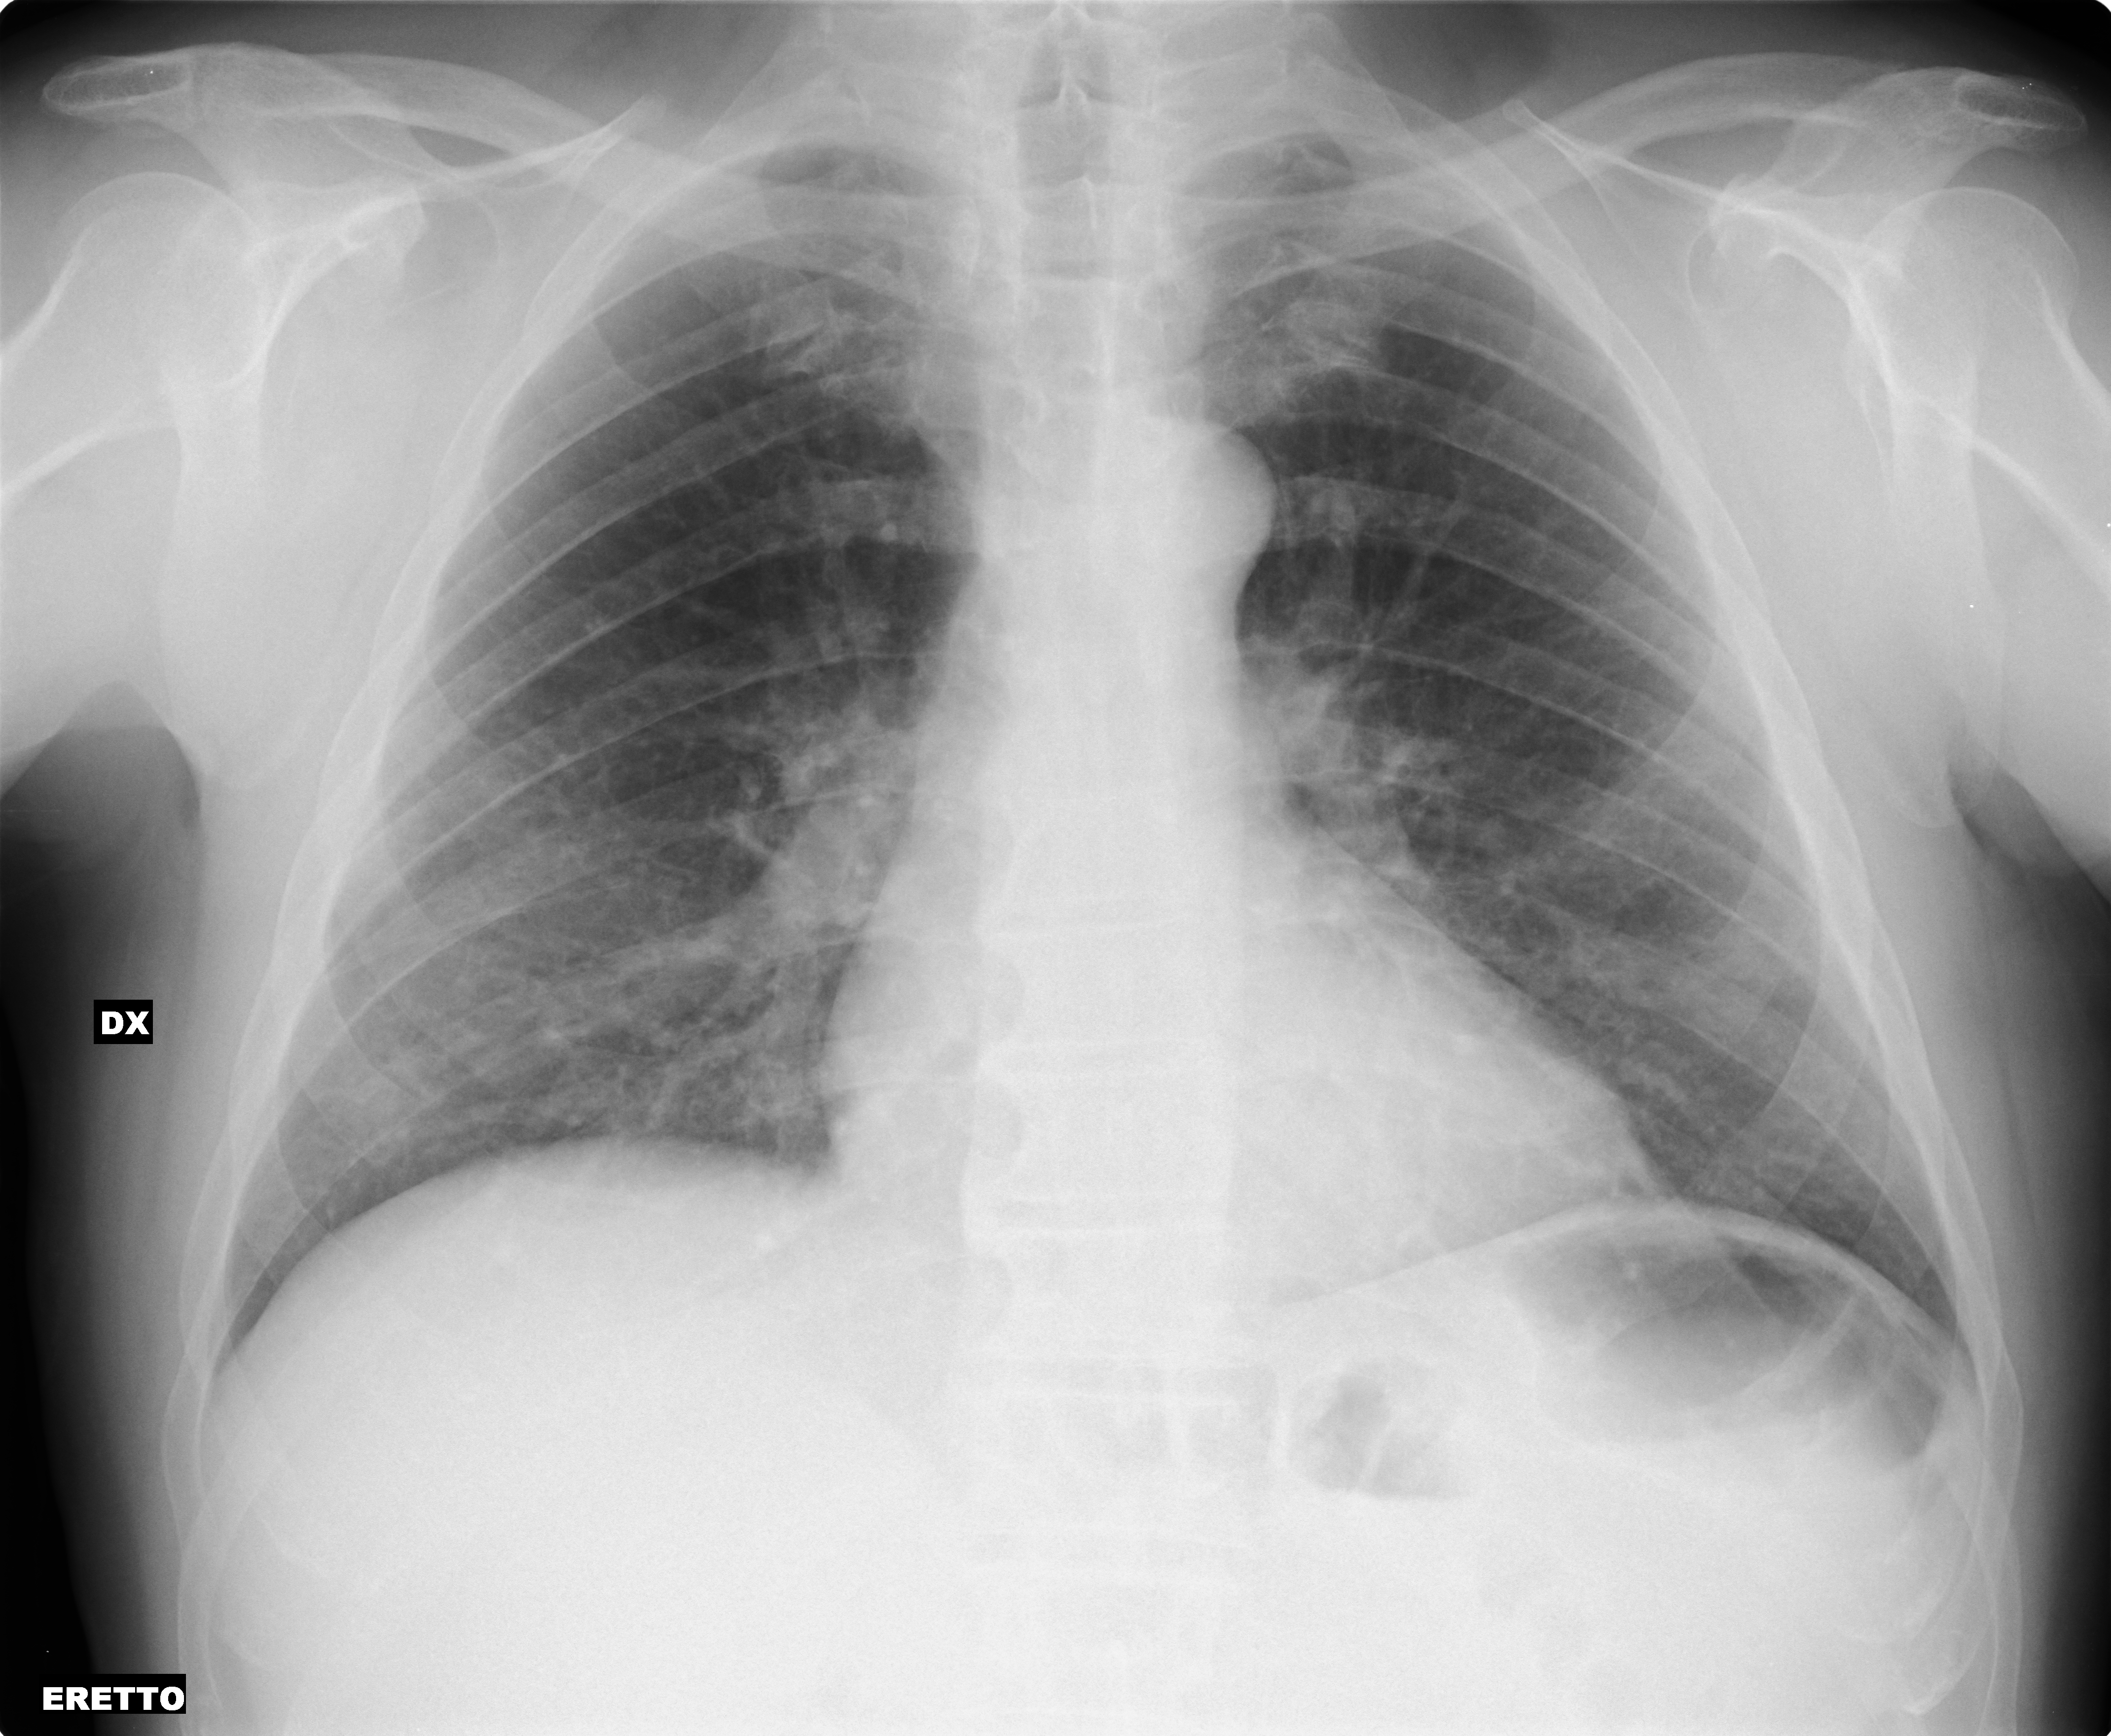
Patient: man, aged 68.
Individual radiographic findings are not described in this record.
Chest X-ray.
SARS-CoV-2 swab:
Positive (virus detected).
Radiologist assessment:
Abnormal finding present.